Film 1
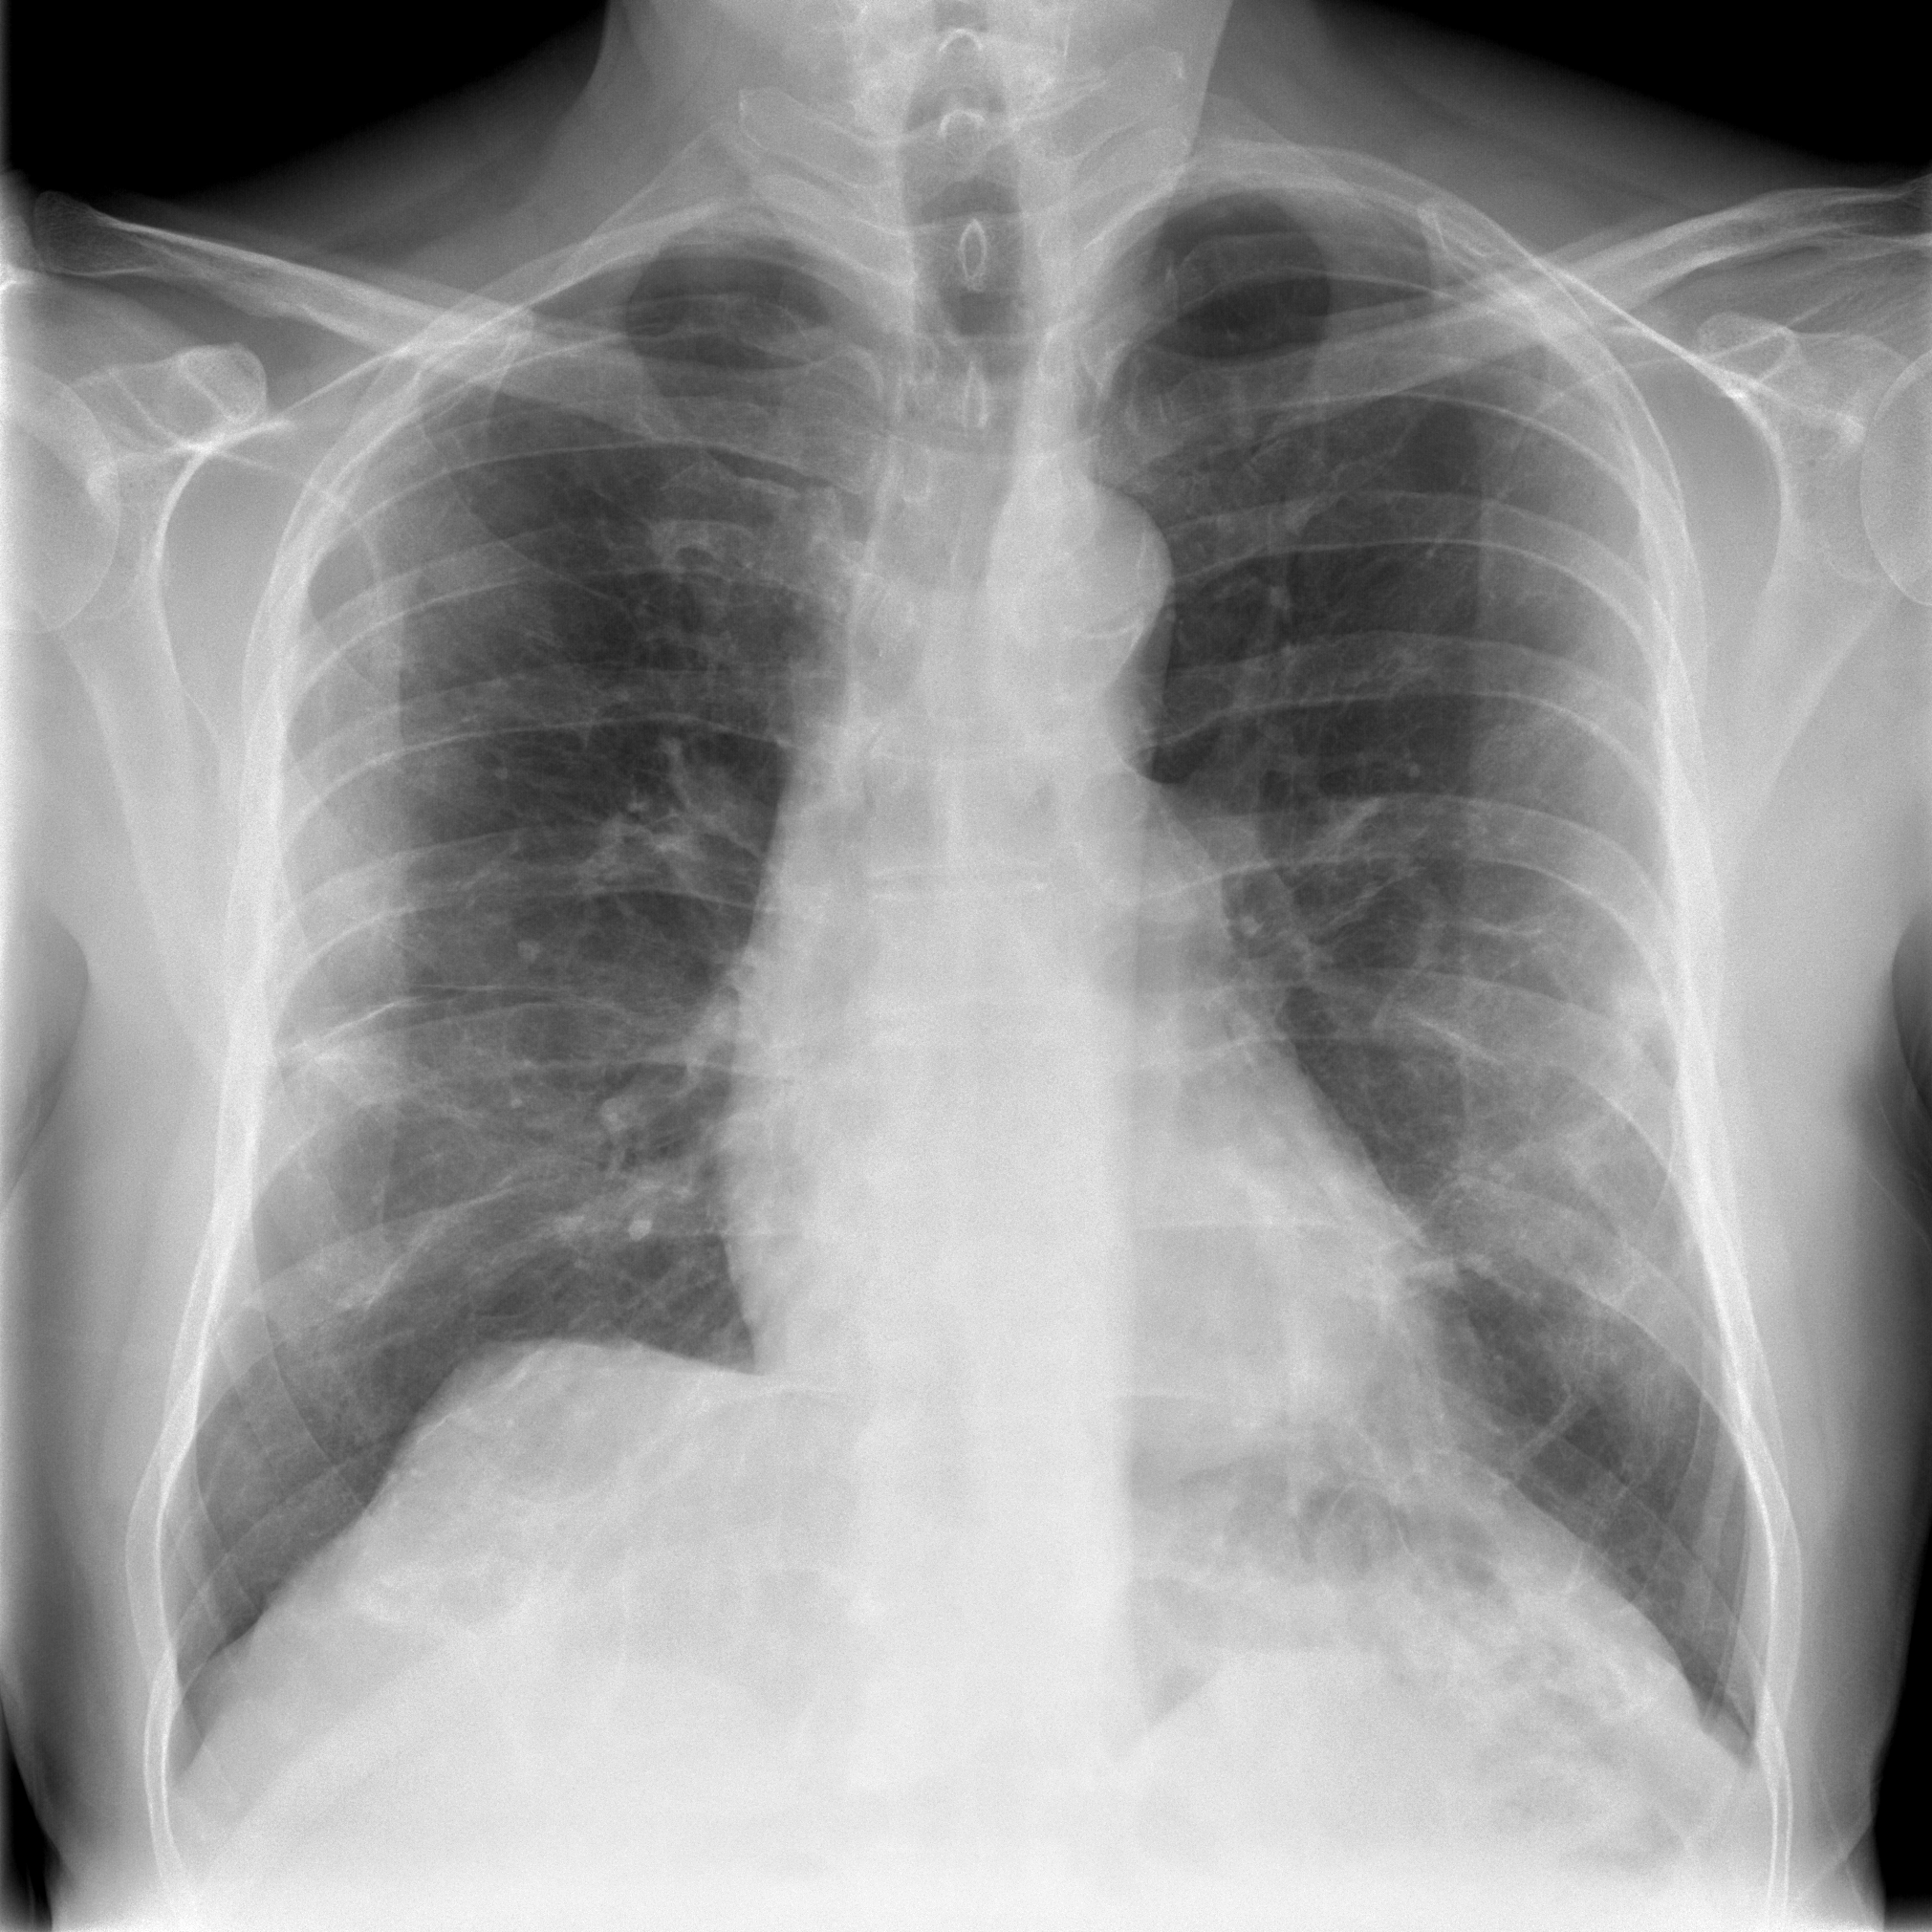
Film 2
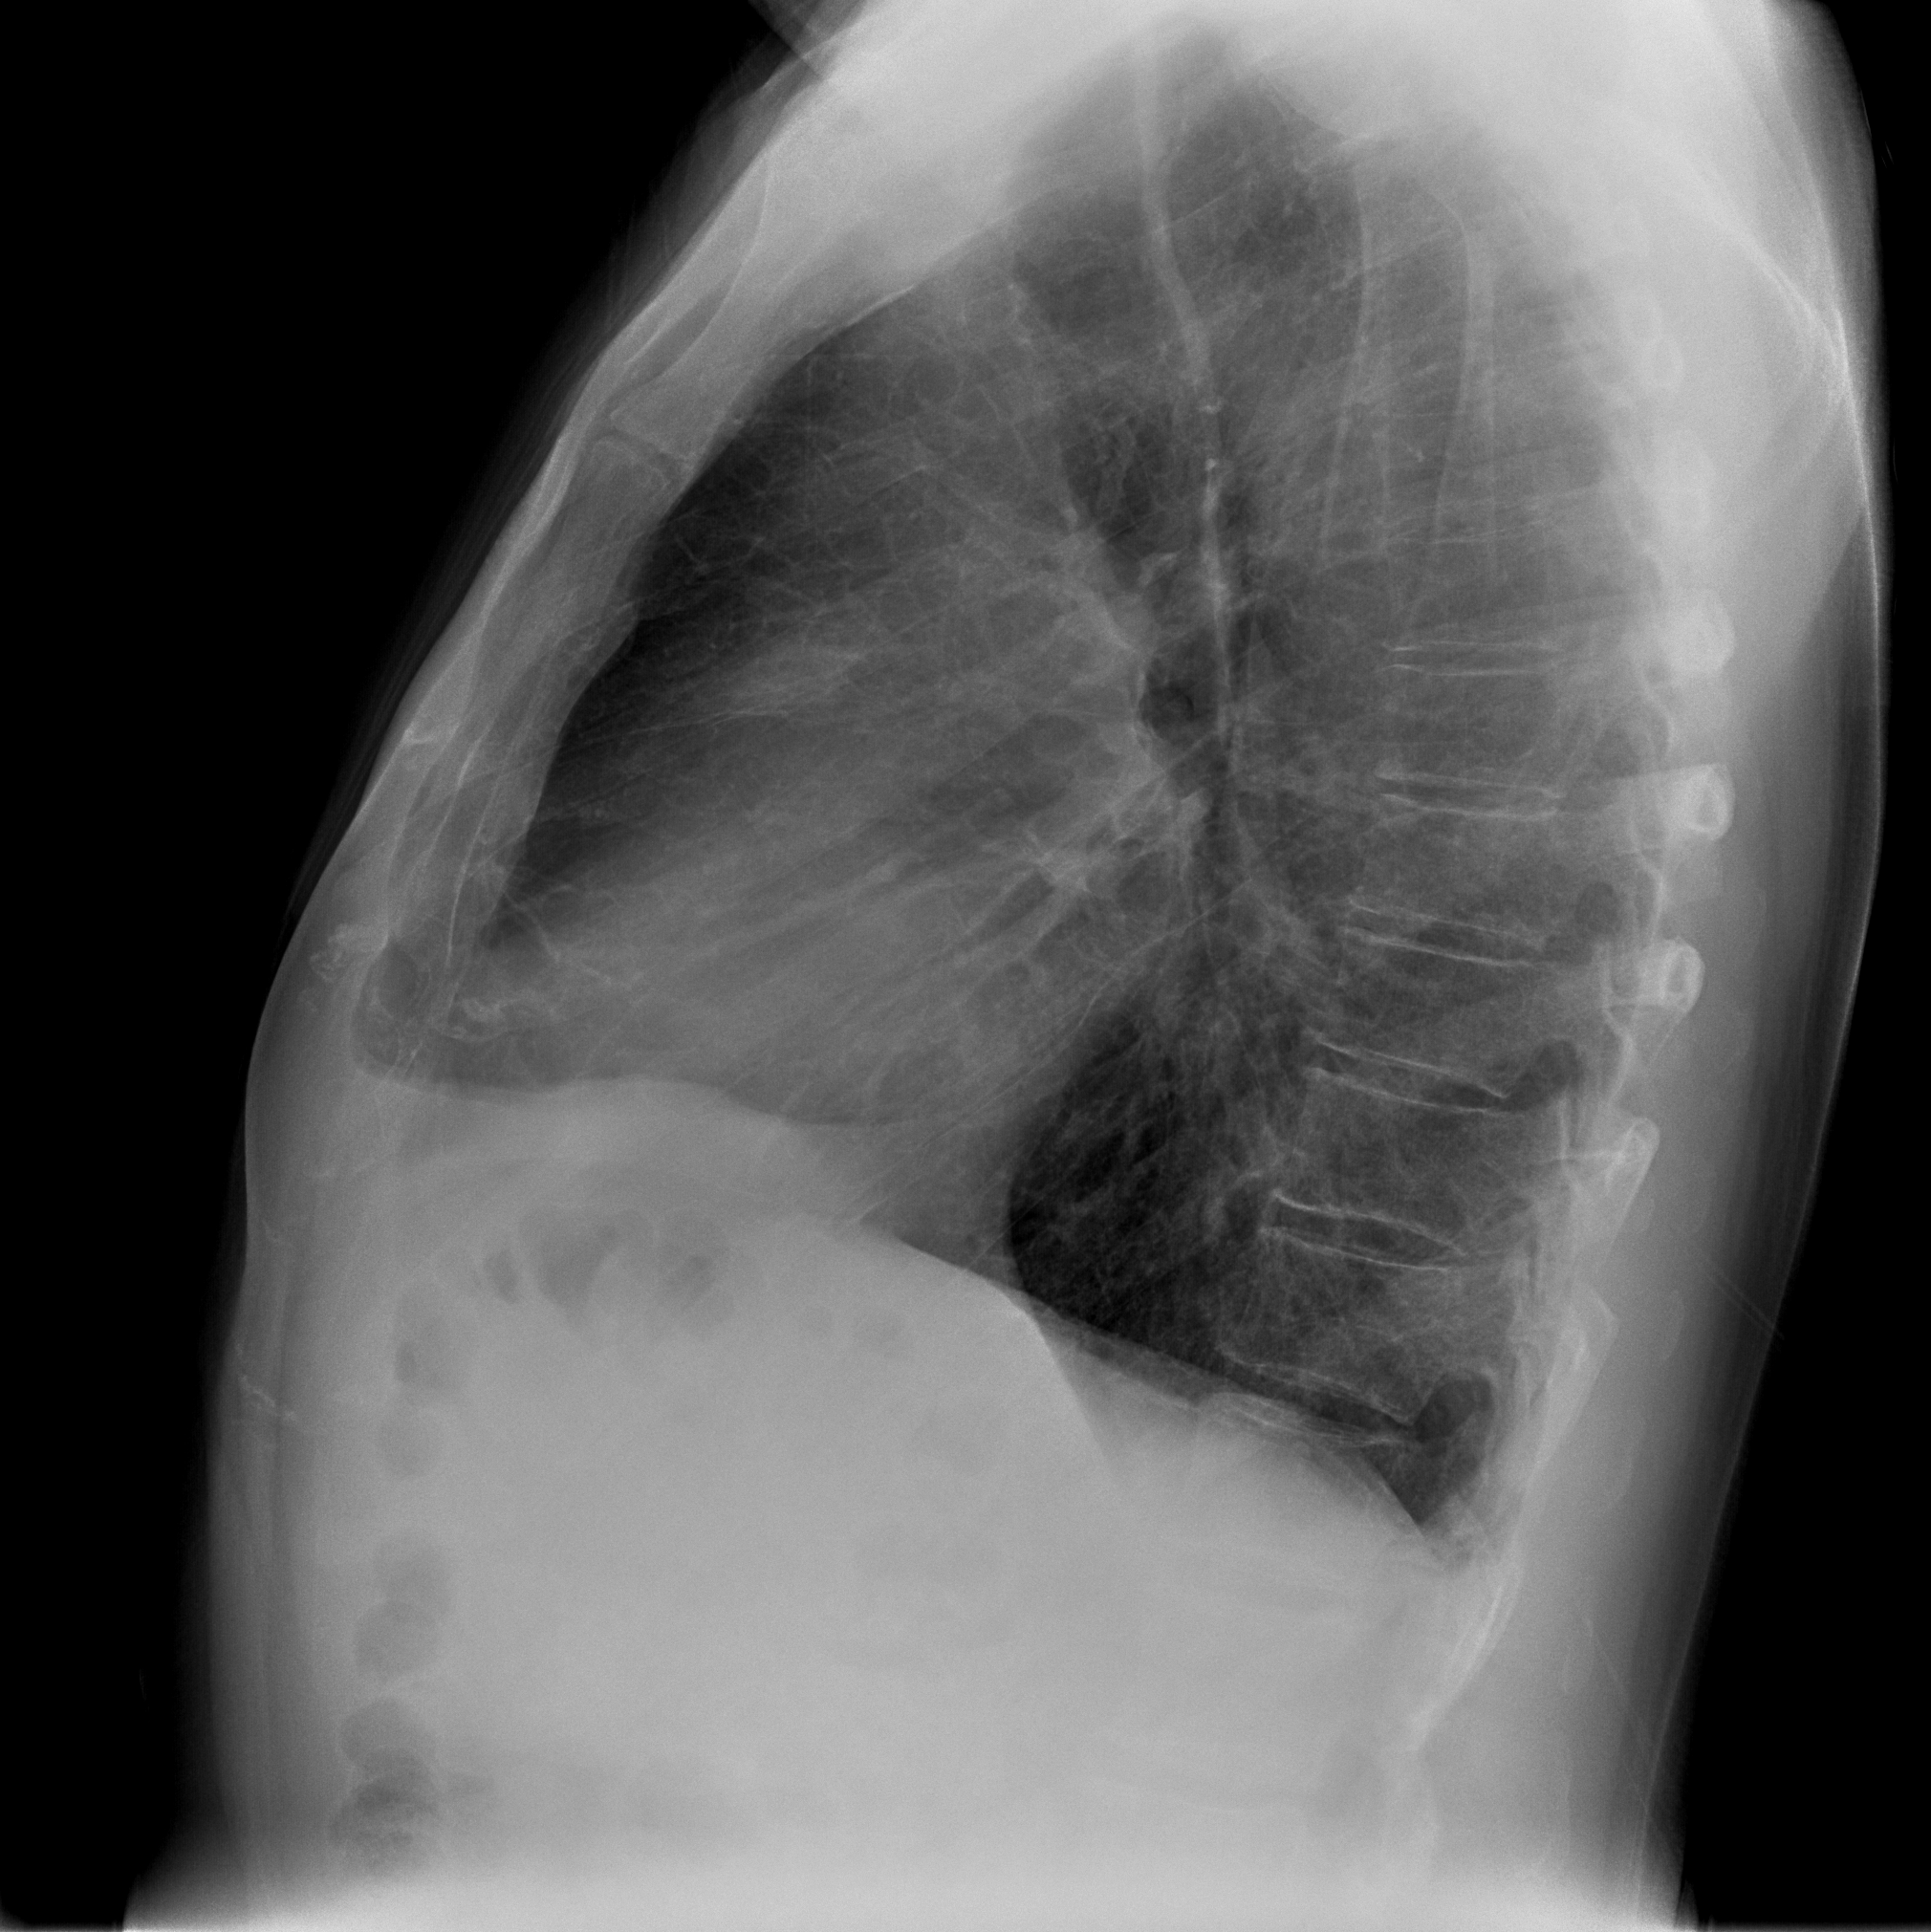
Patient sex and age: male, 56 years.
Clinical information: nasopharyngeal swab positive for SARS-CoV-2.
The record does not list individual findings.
Chest radiographs from one examination: PA (Film 1), lateral (Film 2).
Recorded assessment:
Abnormal (finding recorded).